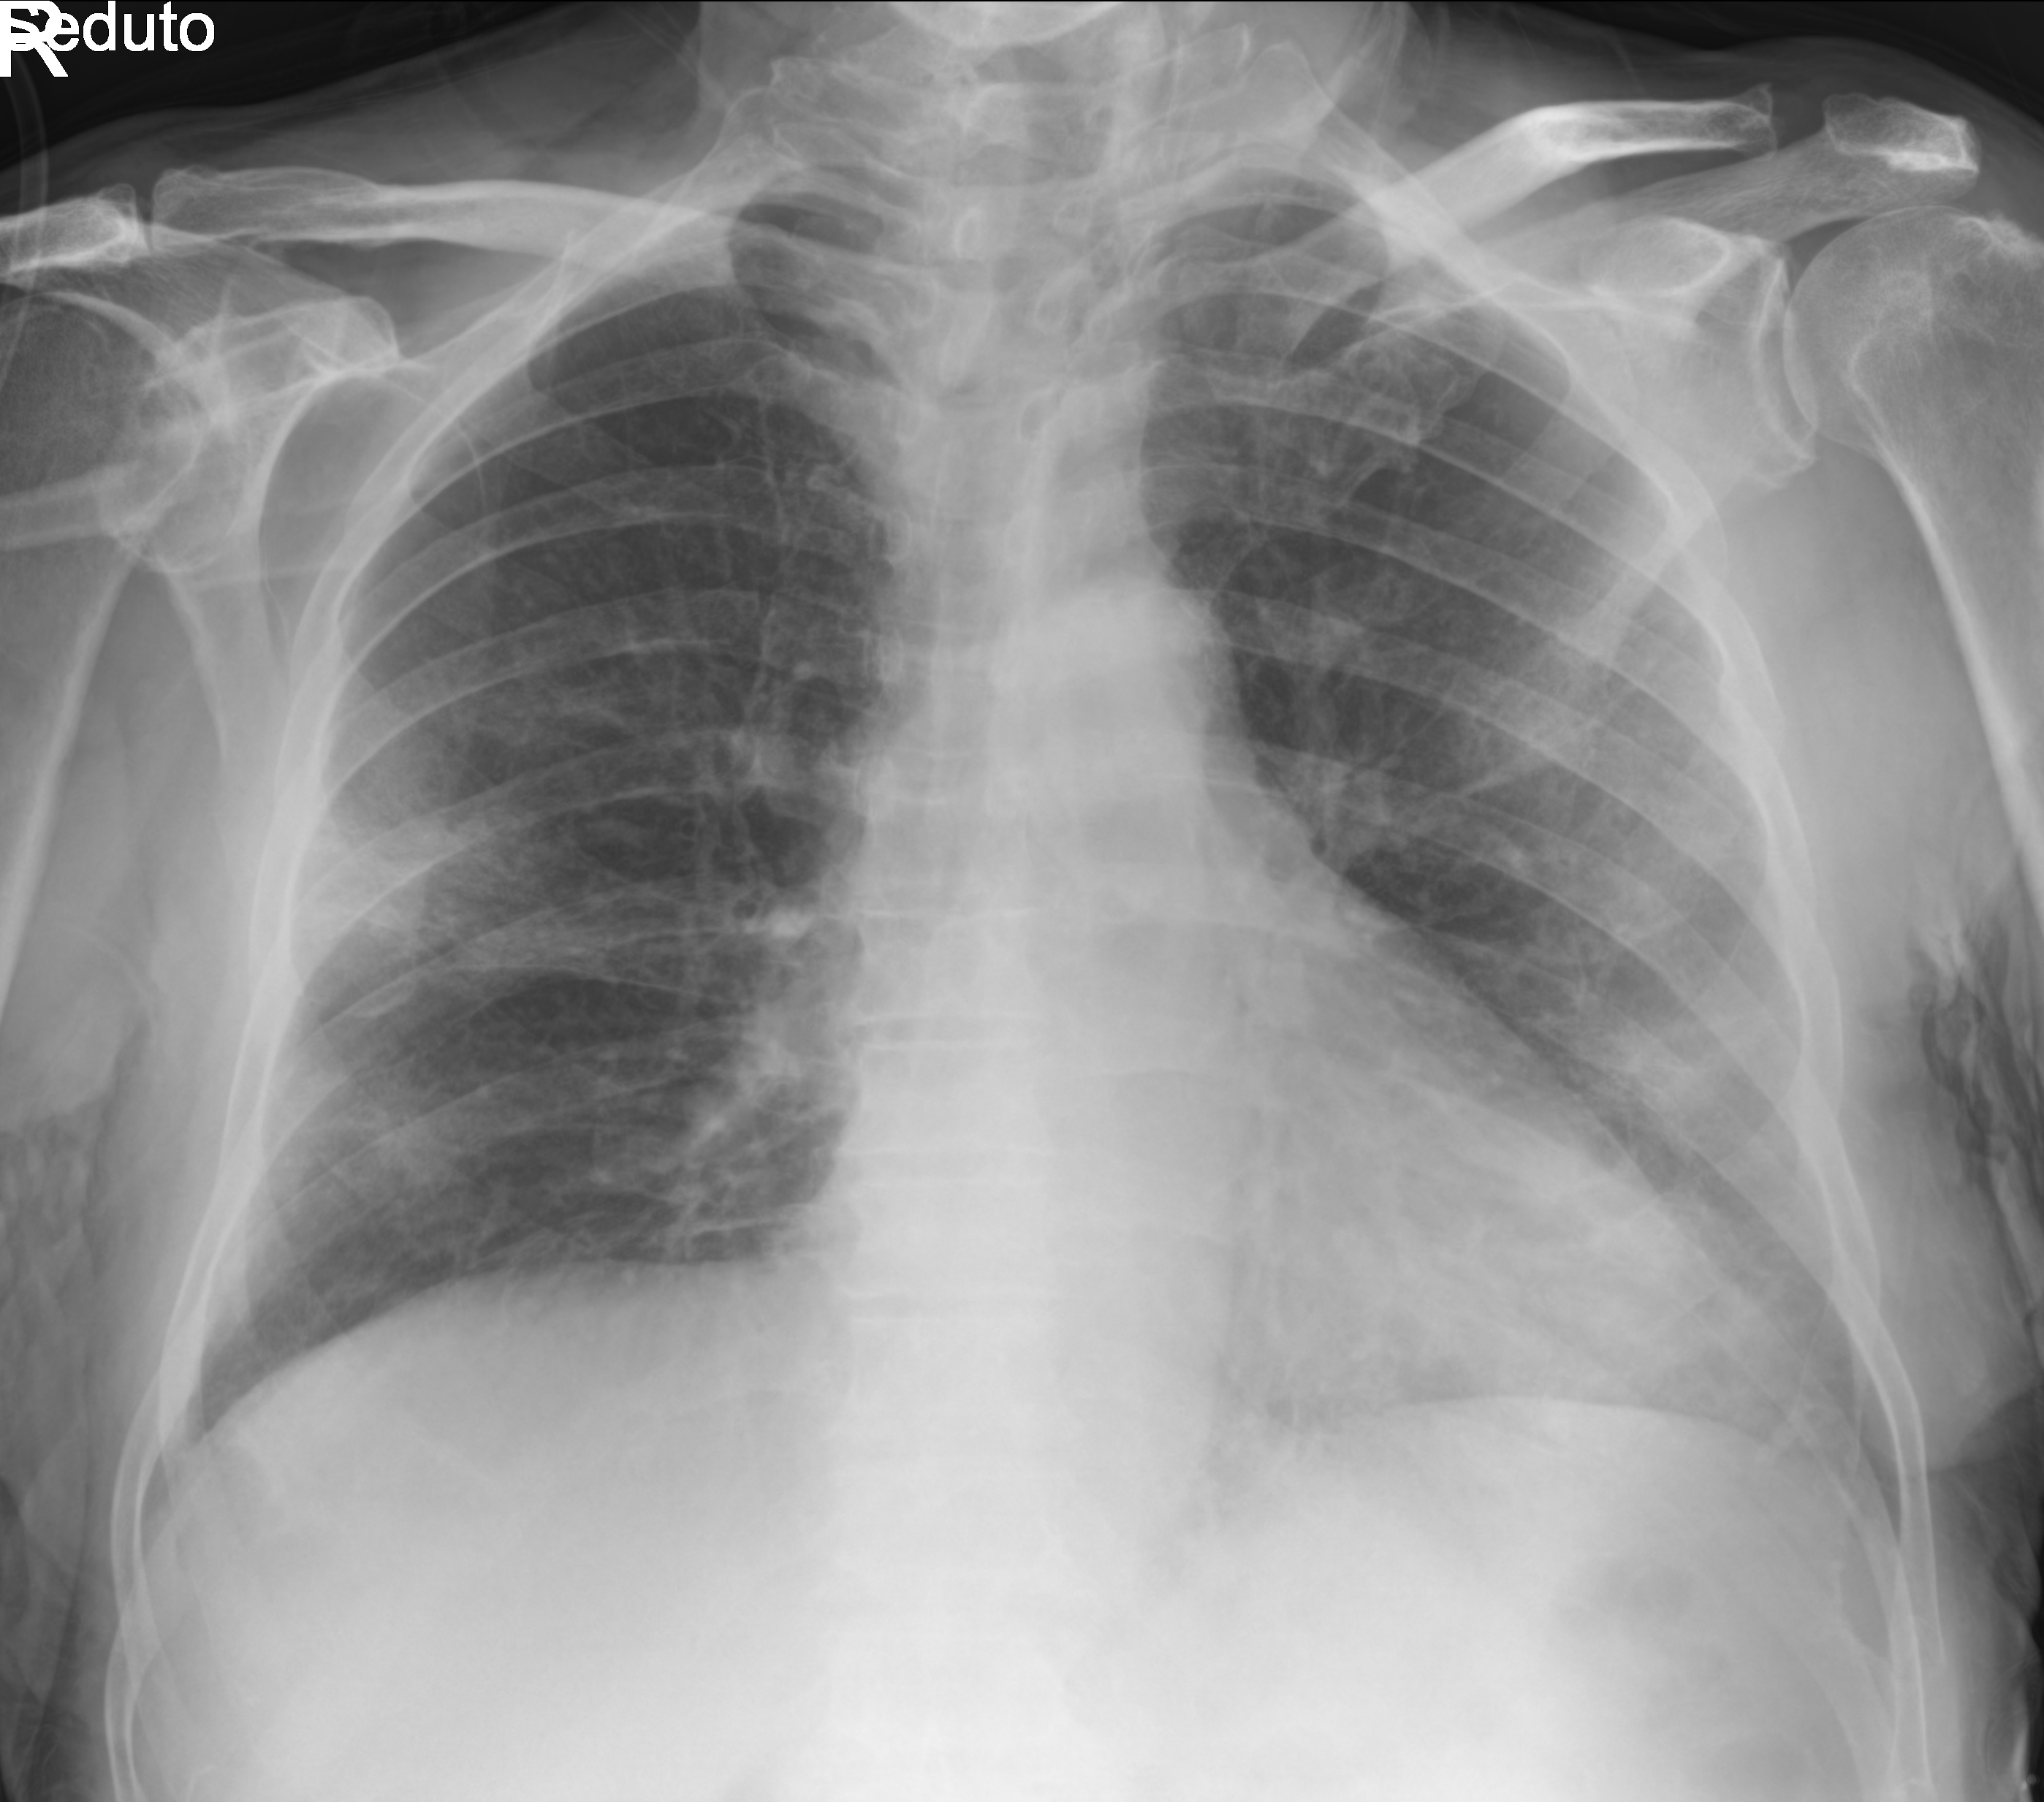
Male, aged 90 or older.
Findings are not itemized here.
Radiograph of the thorax, AP projection.
LABORATORY (SARS-CoV-2, nasopharyngeal swab):
Positive.